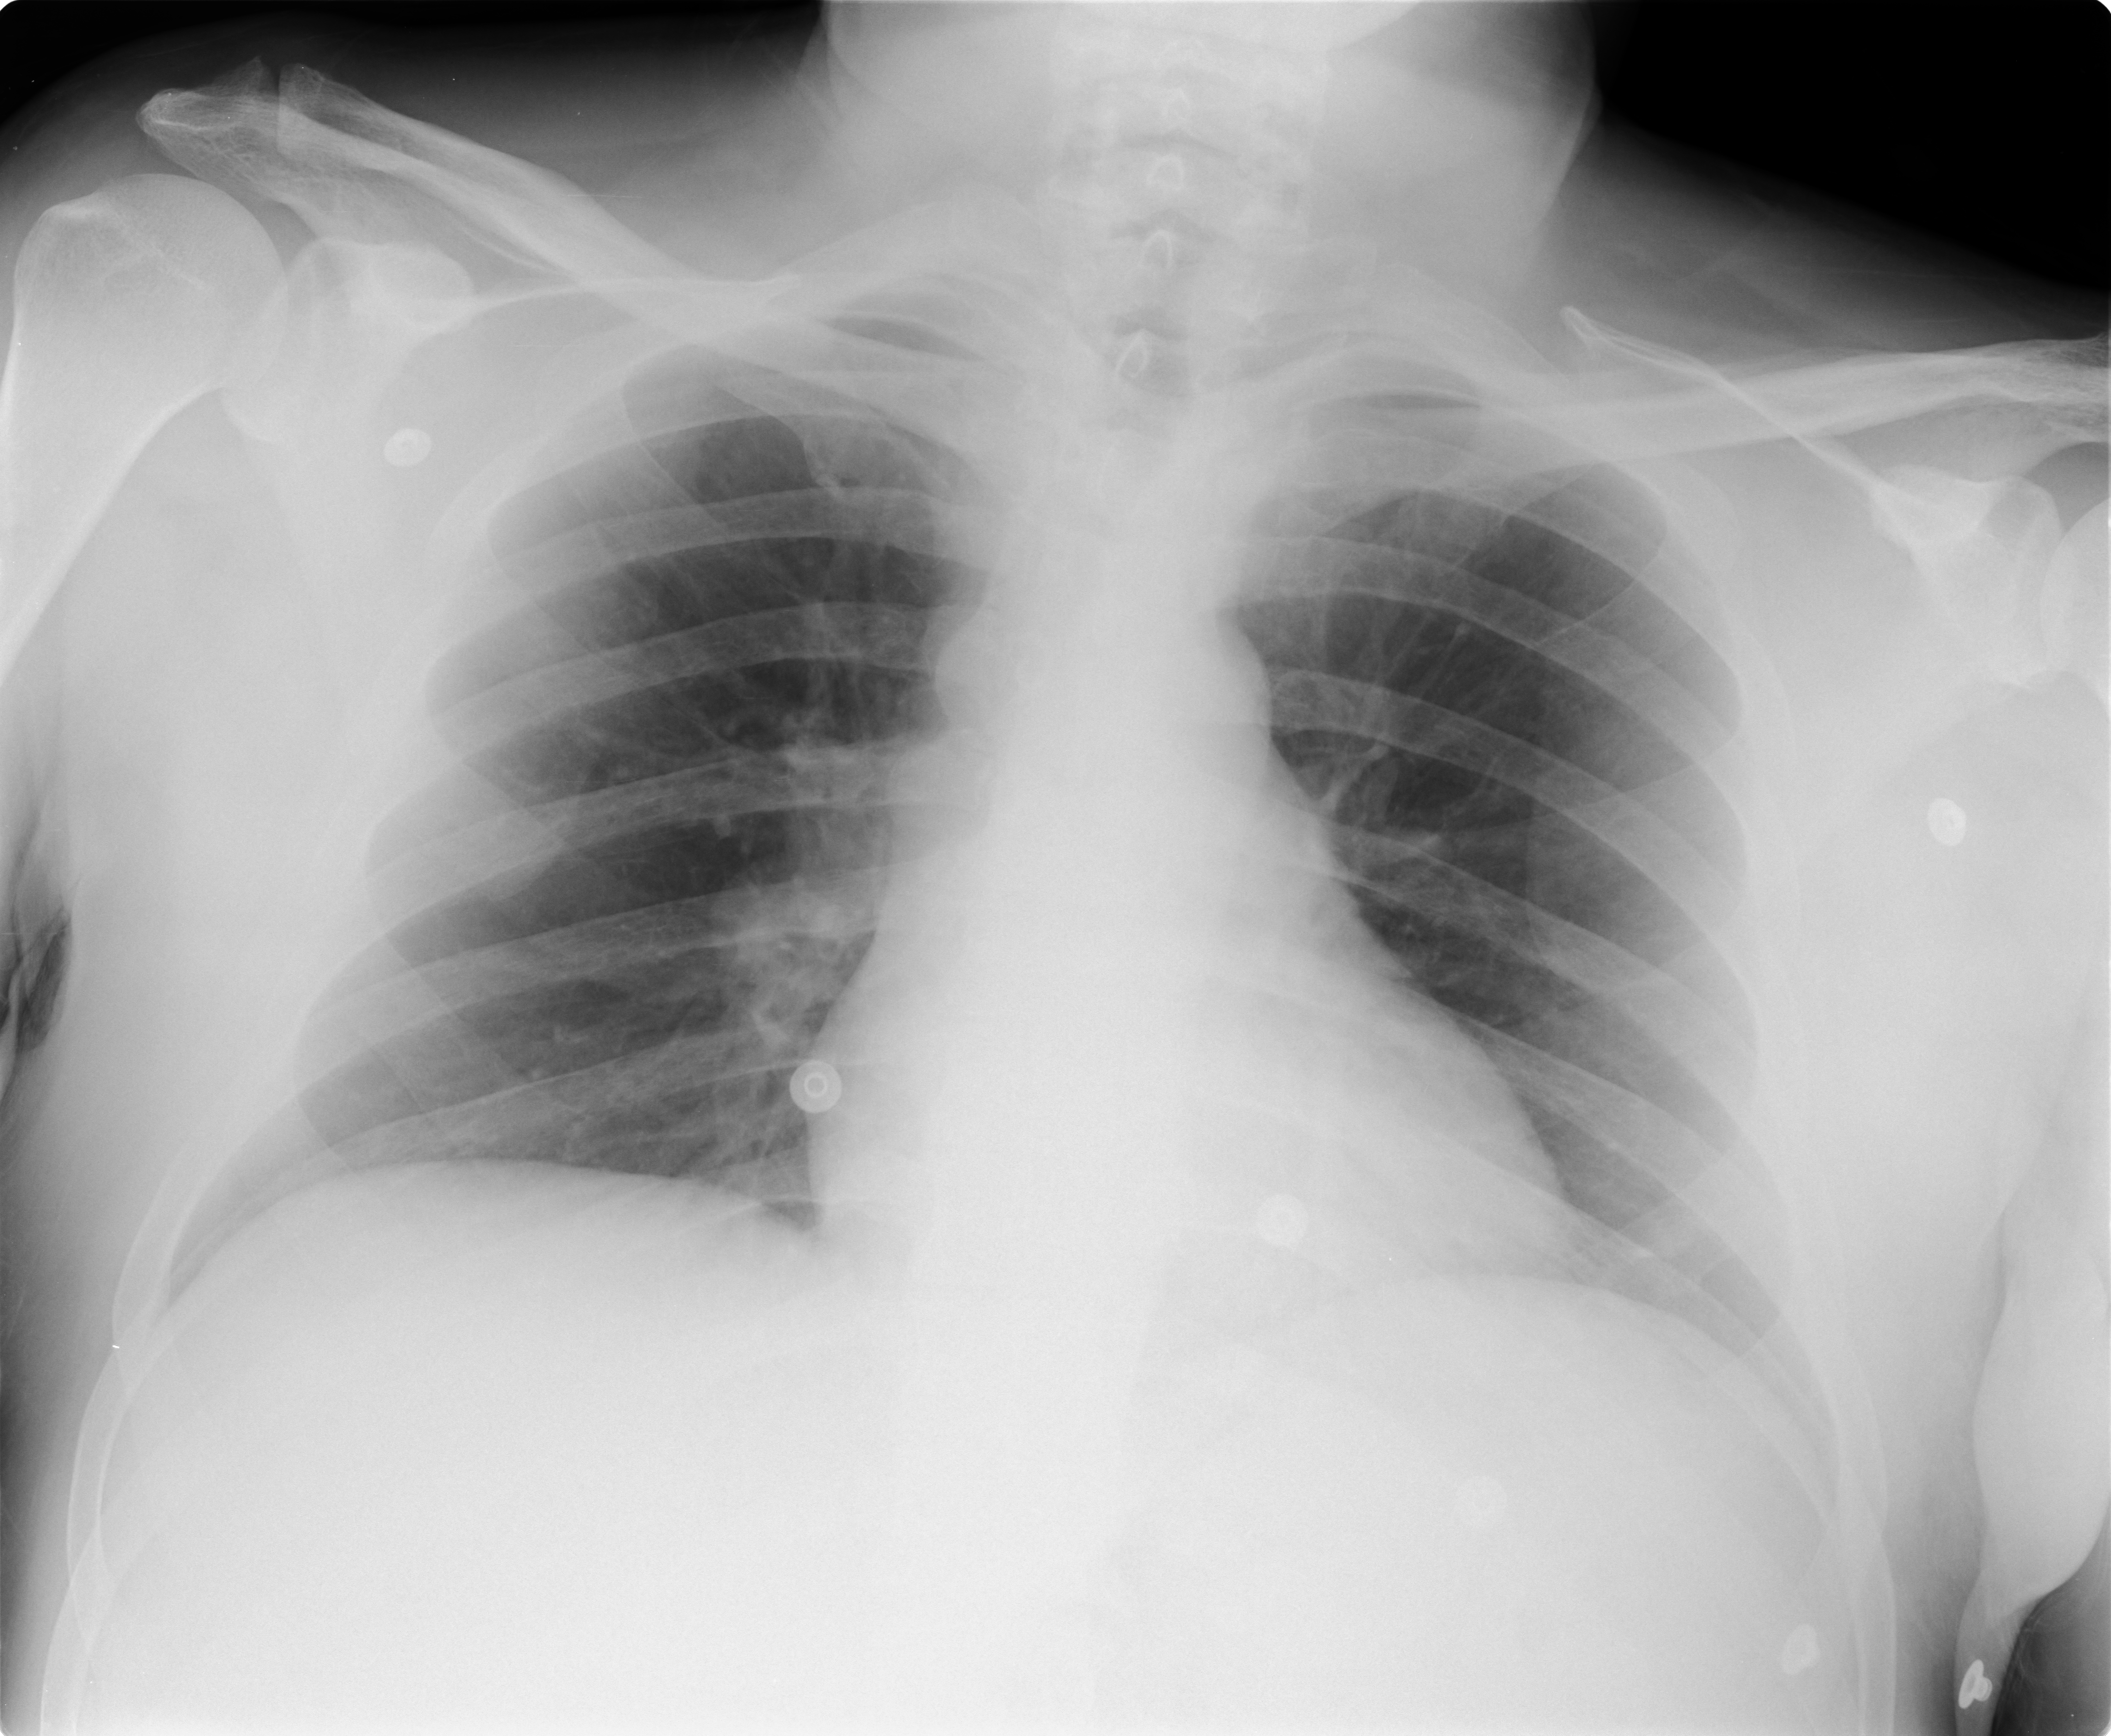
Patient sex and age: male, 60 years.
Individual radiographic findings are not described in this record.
This is a radiograph of the chest.
The patient's COVID-19 swab test came back negative.
On radiologist review, no apparent lung pathology was seen.